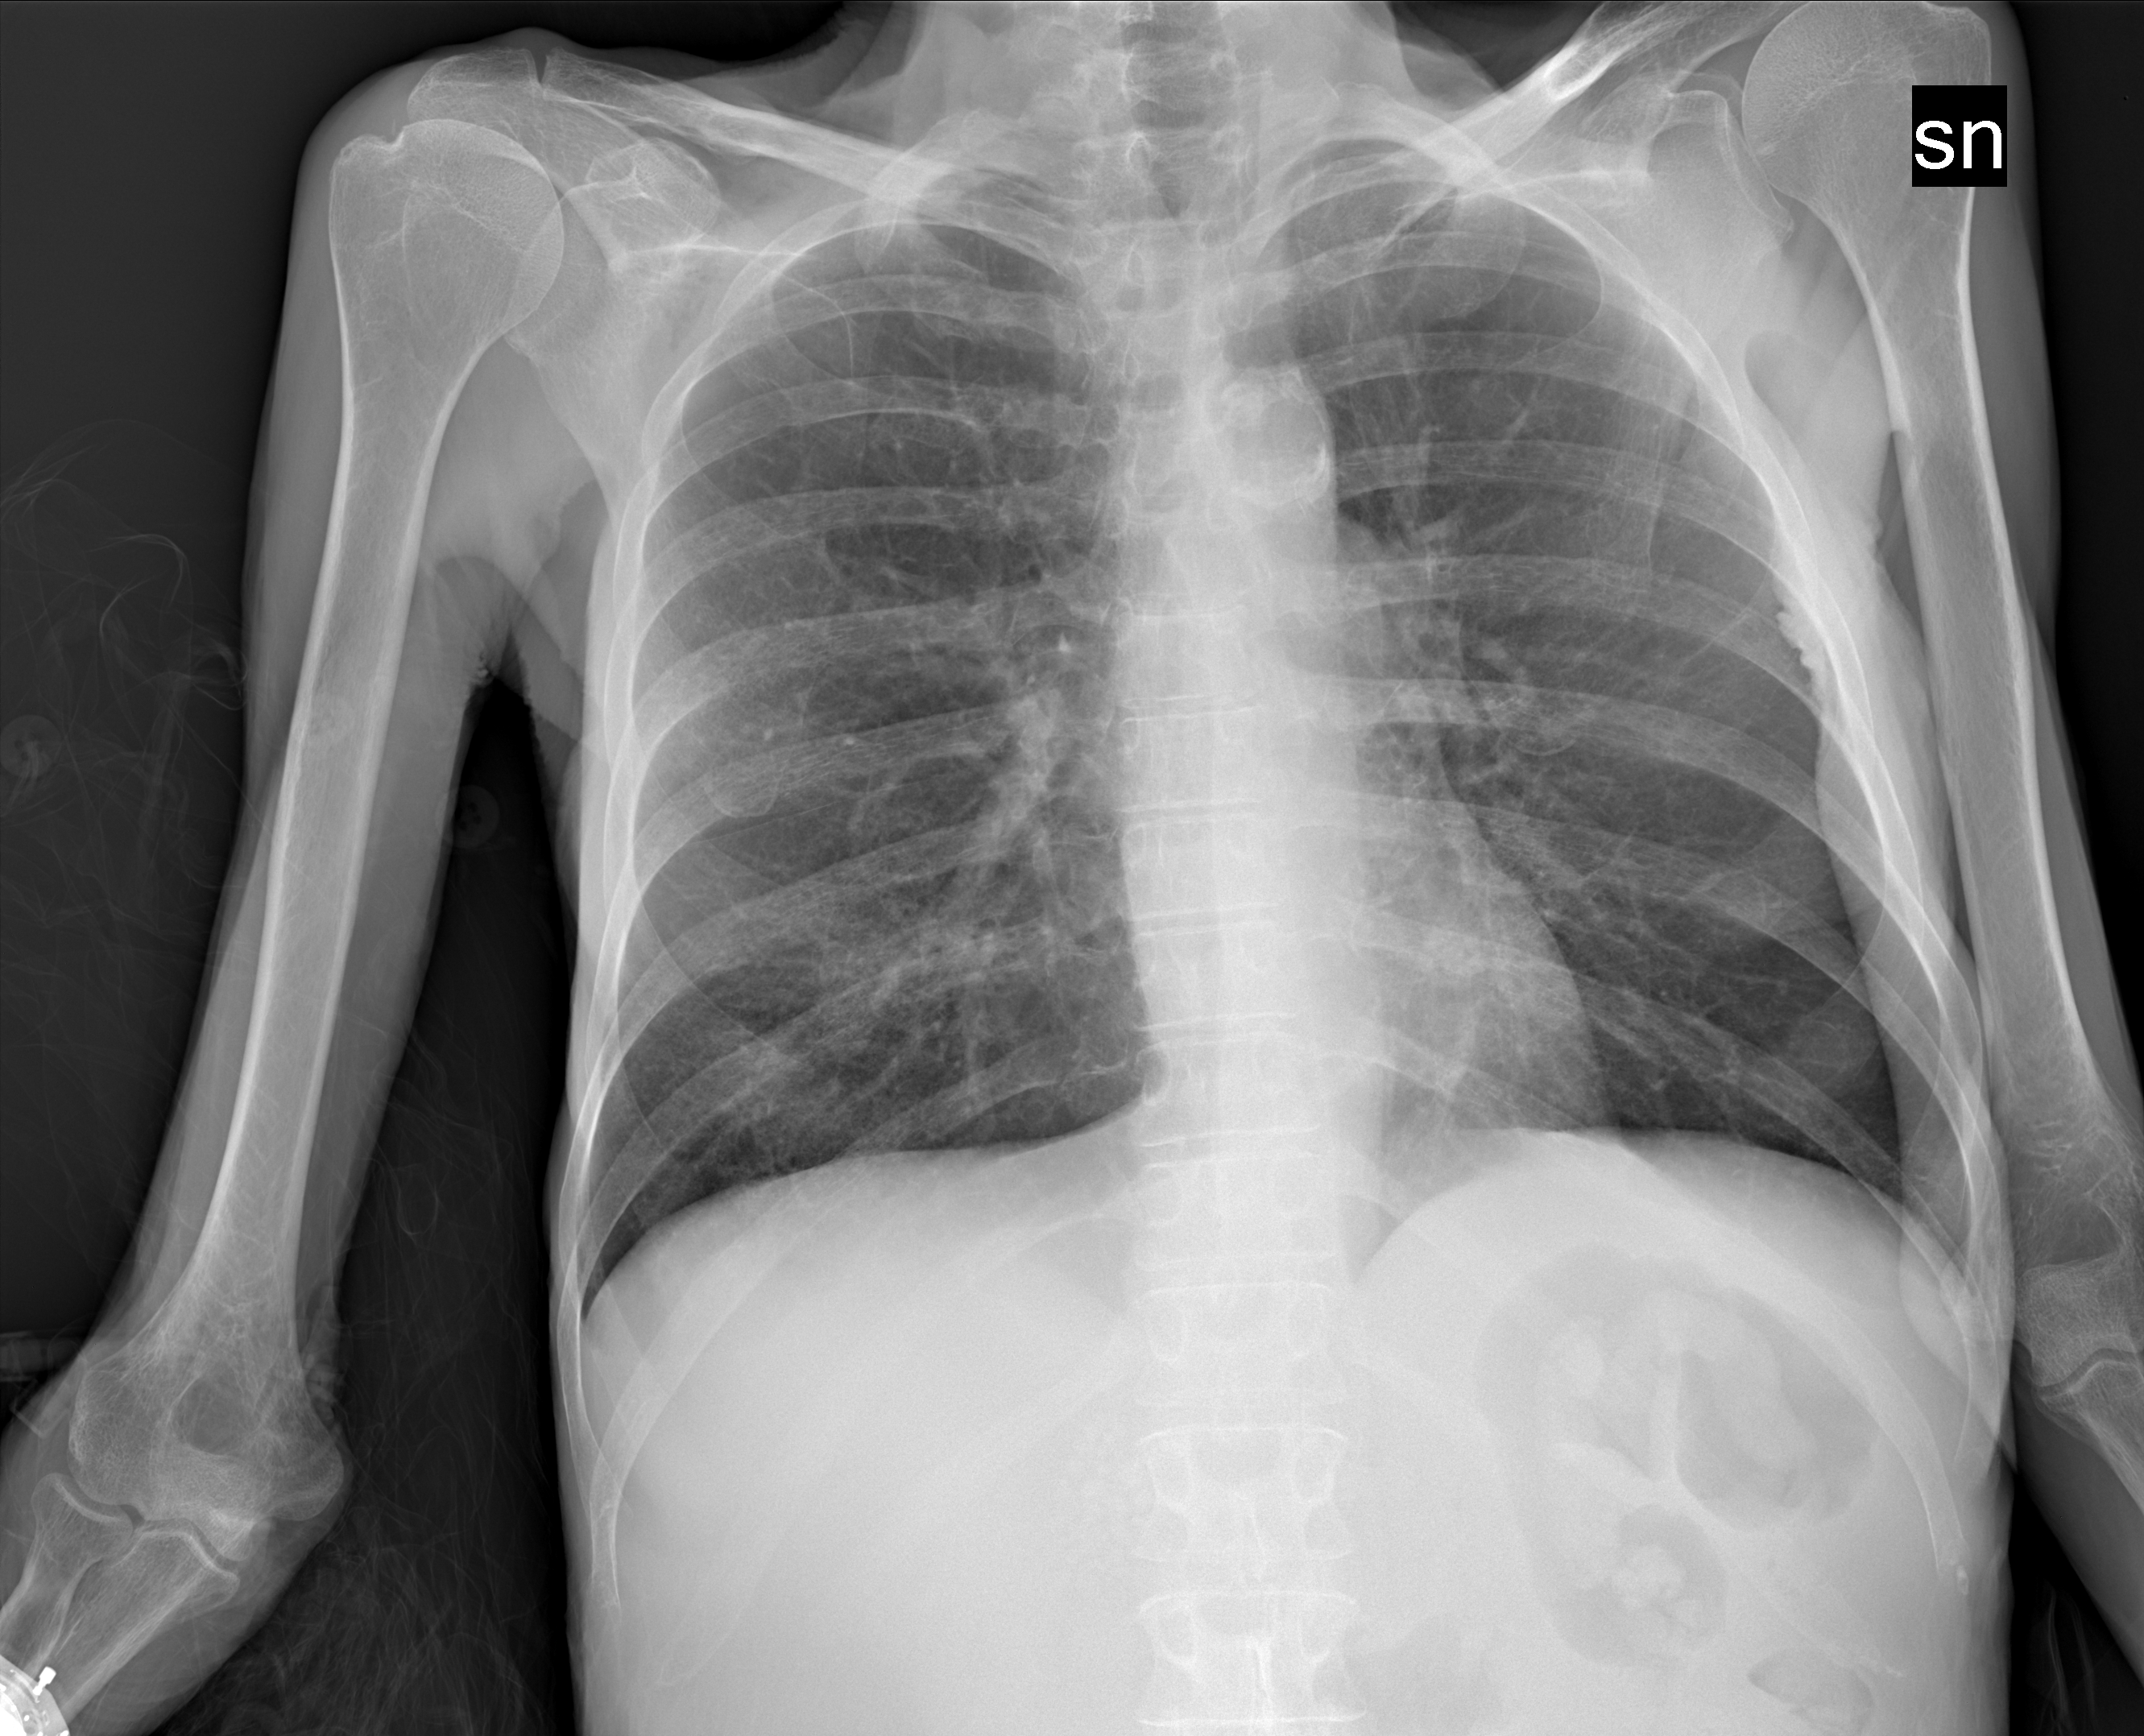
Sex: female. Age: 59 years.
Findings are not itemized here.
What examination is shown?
This is a chest radiograph in the anteroposterior (AP) projection.
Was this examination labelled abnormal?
Yes. A radiological abnormality was recorded on review by radiologists.
The patient's COVID-19 swab test came back positive.